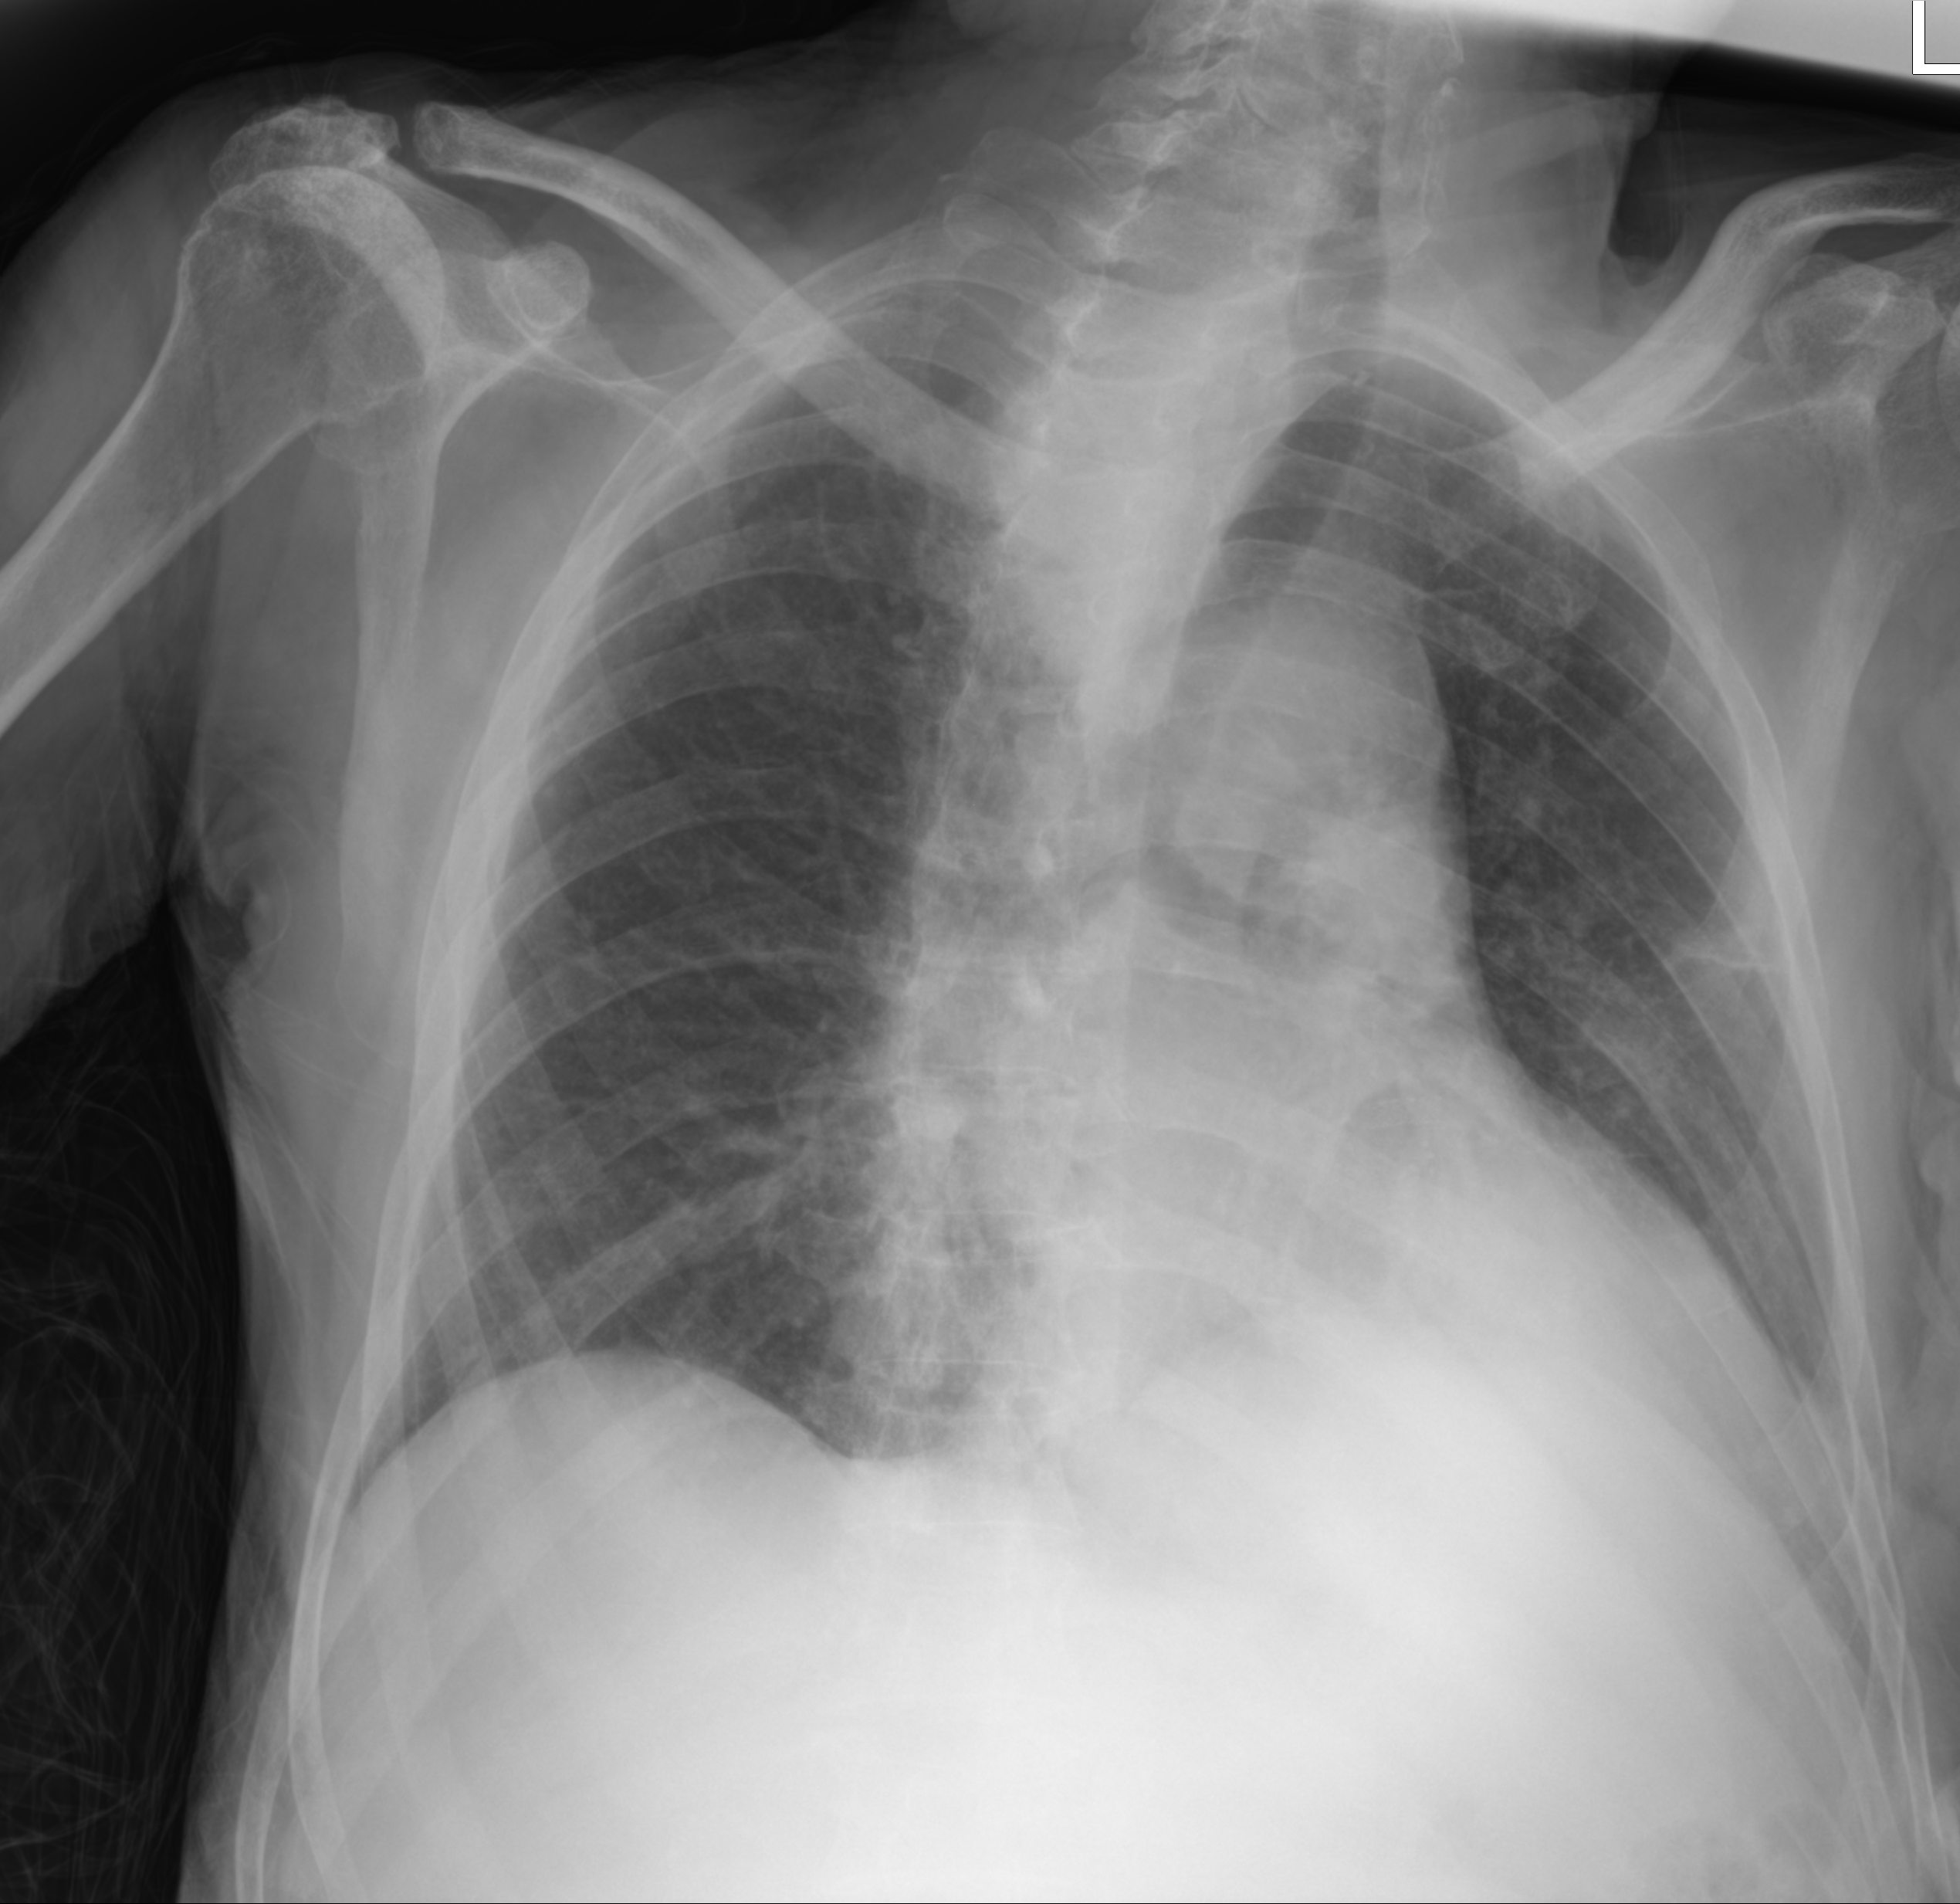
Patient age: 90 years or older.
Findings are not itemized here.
{"study": "chest X-ray", "view": "anteroposterior (AP)", "patient_sex": "male", "sars_cov_2_swab": "positive (virus detected)"}